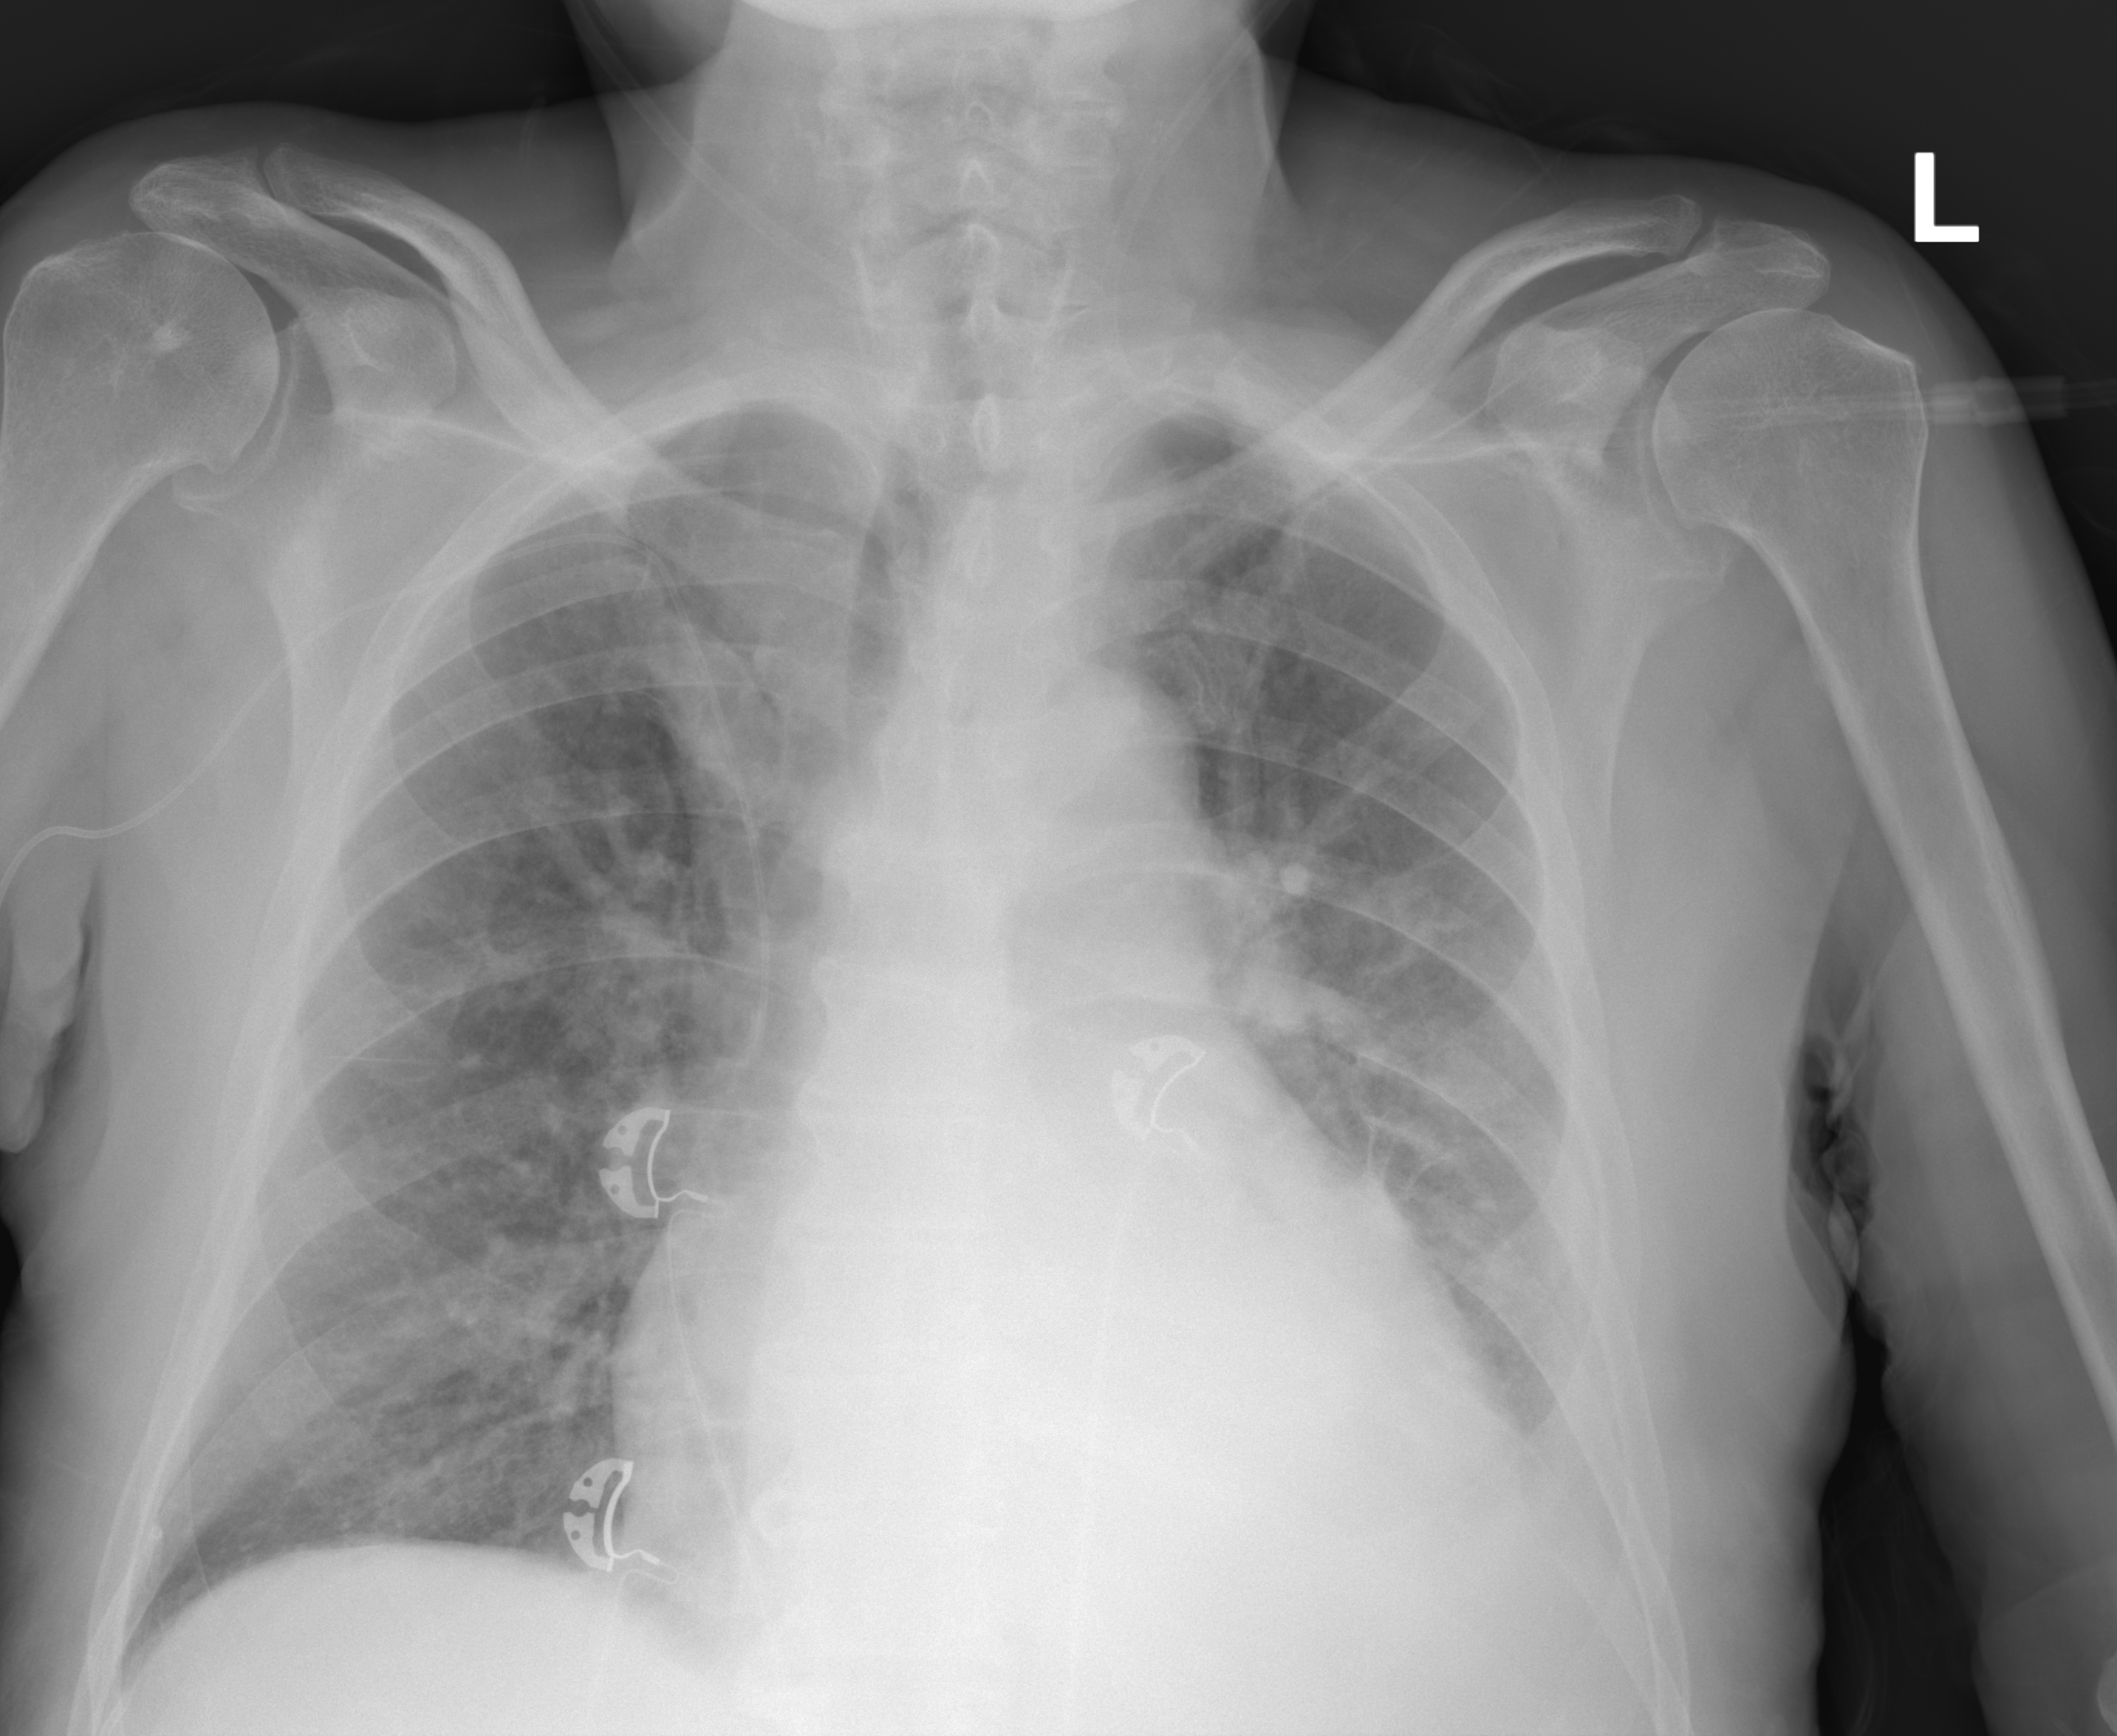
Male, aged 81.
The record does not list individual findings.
Chest X-ray, anteroposterior (AP) projection.
SARS-CoV-2 swab:
Positive (virus detected).
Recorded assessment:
Abnormal (finding recorded).